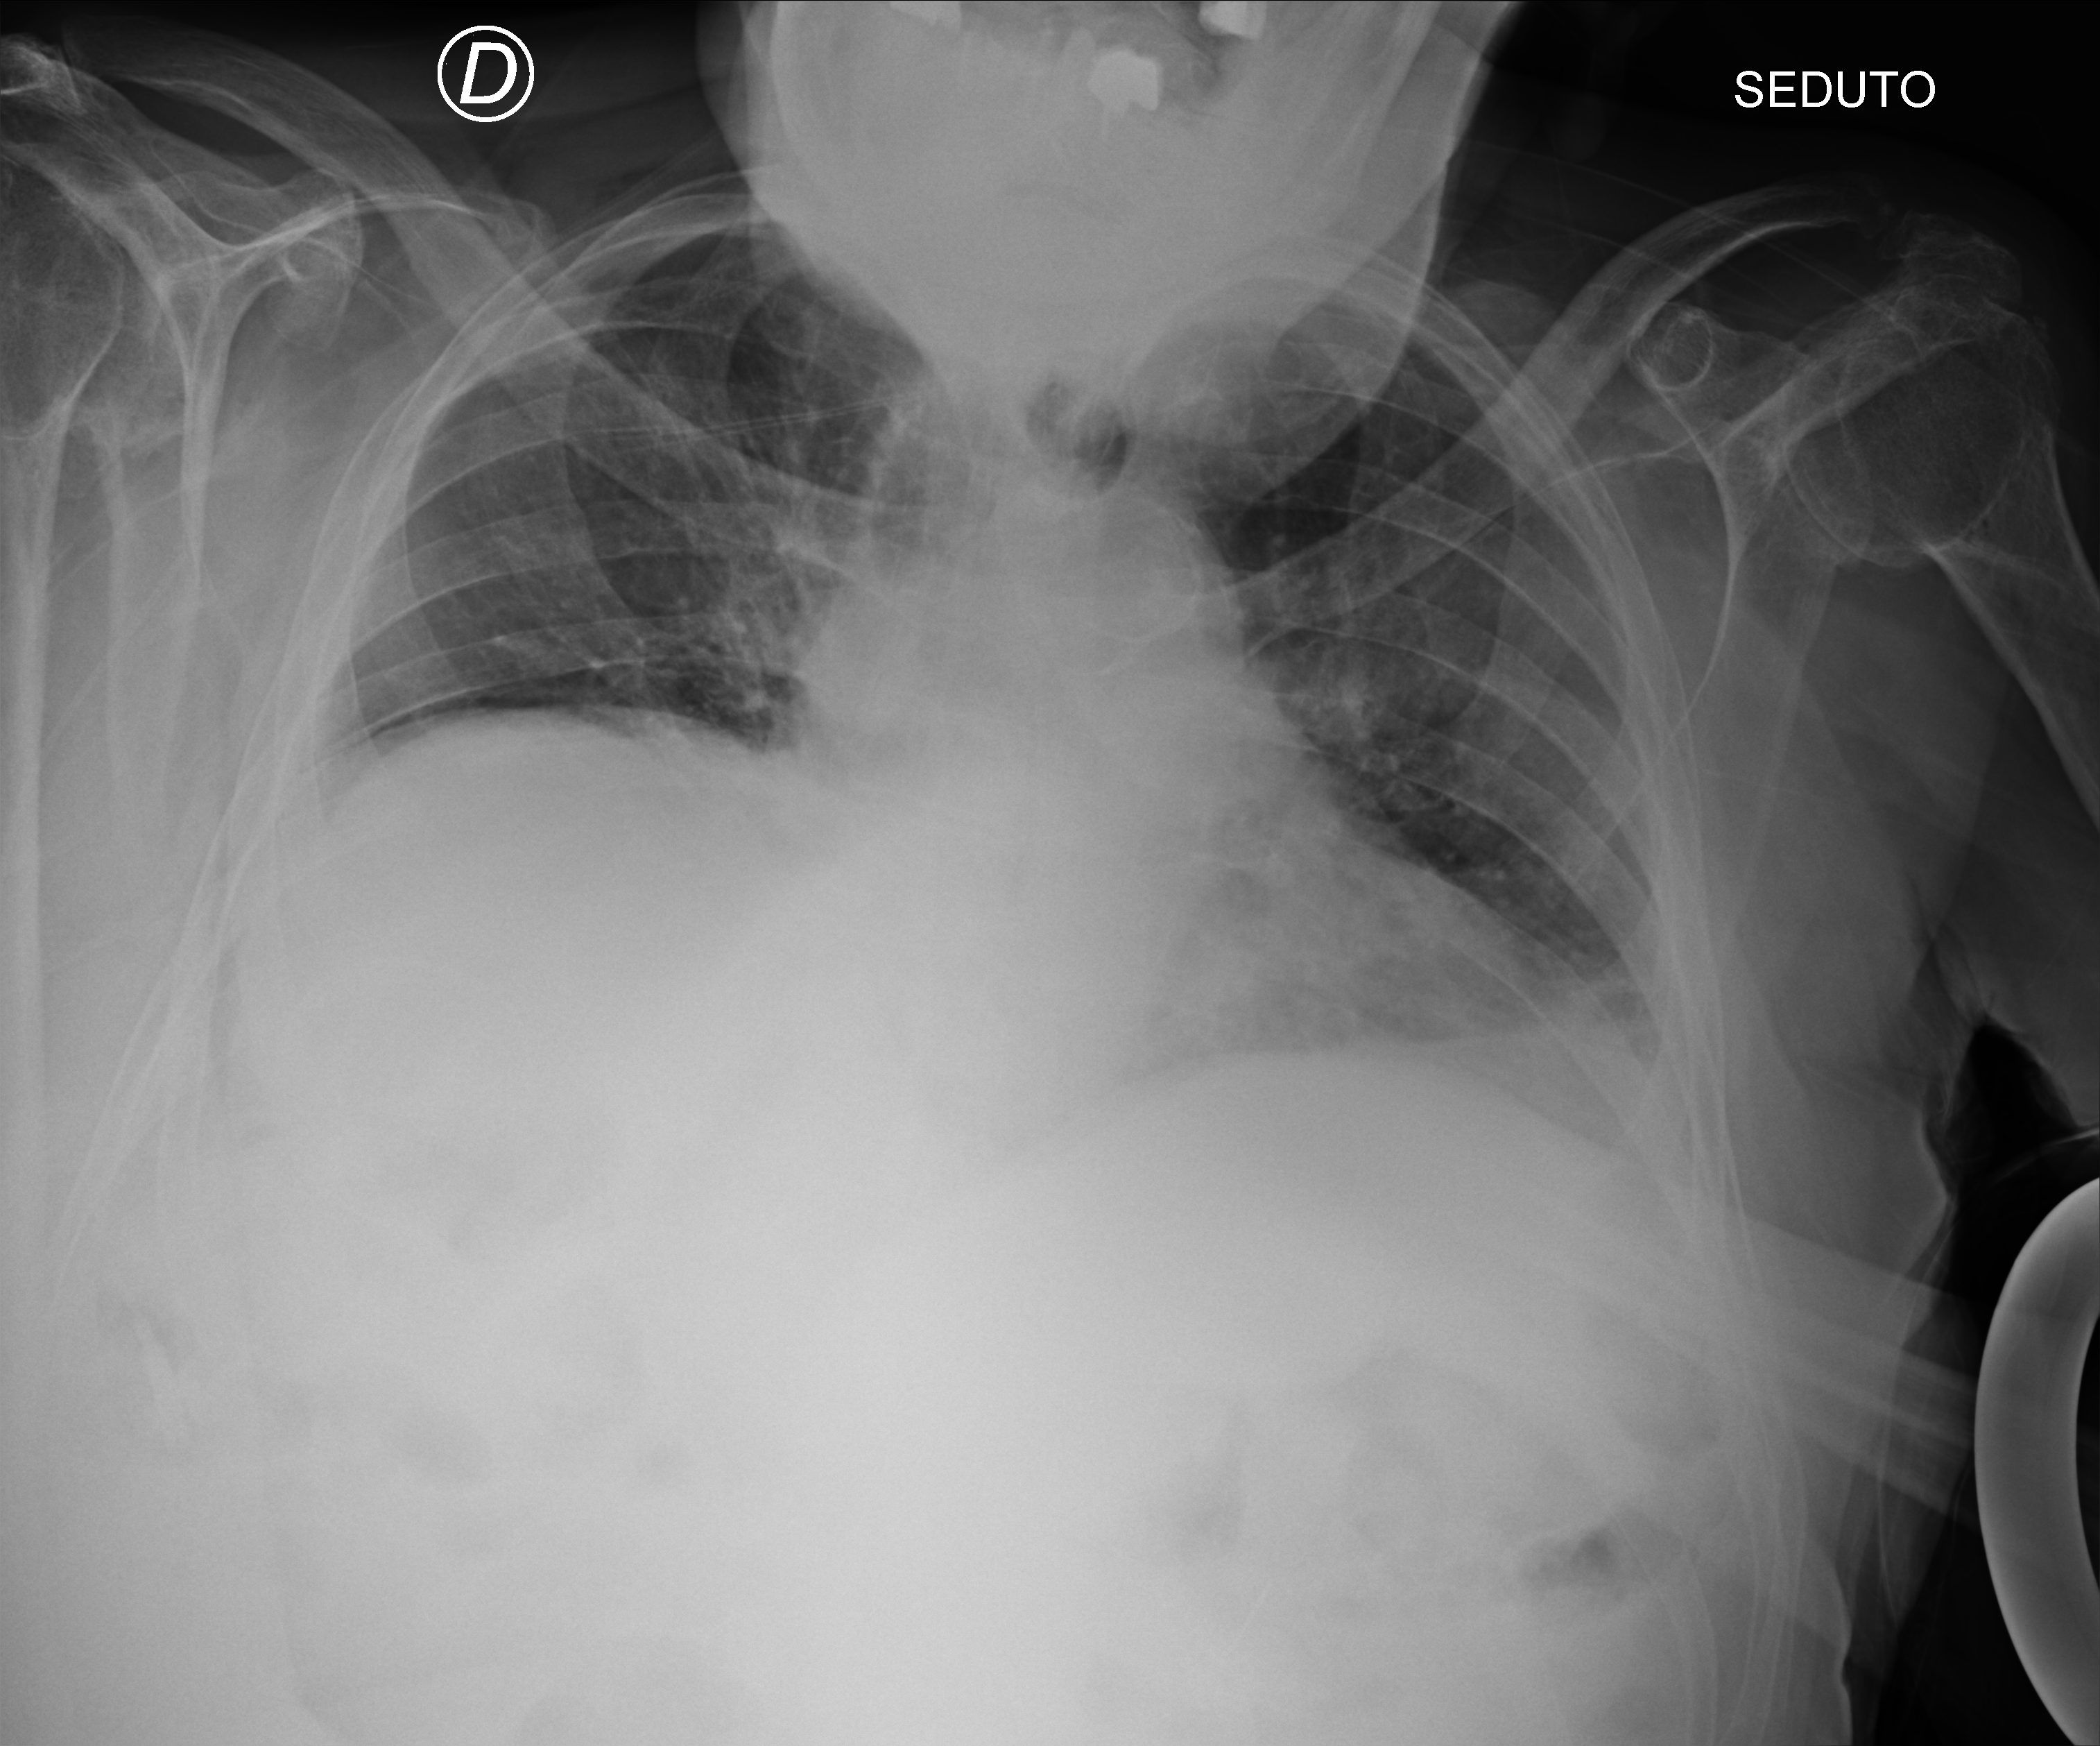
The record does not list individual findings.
{
  "exam": "chest radiograph",
  "projection": "AP",
  "covid19_swab": "negative",
  "recorded_assessment": "abnormal finding present"
}